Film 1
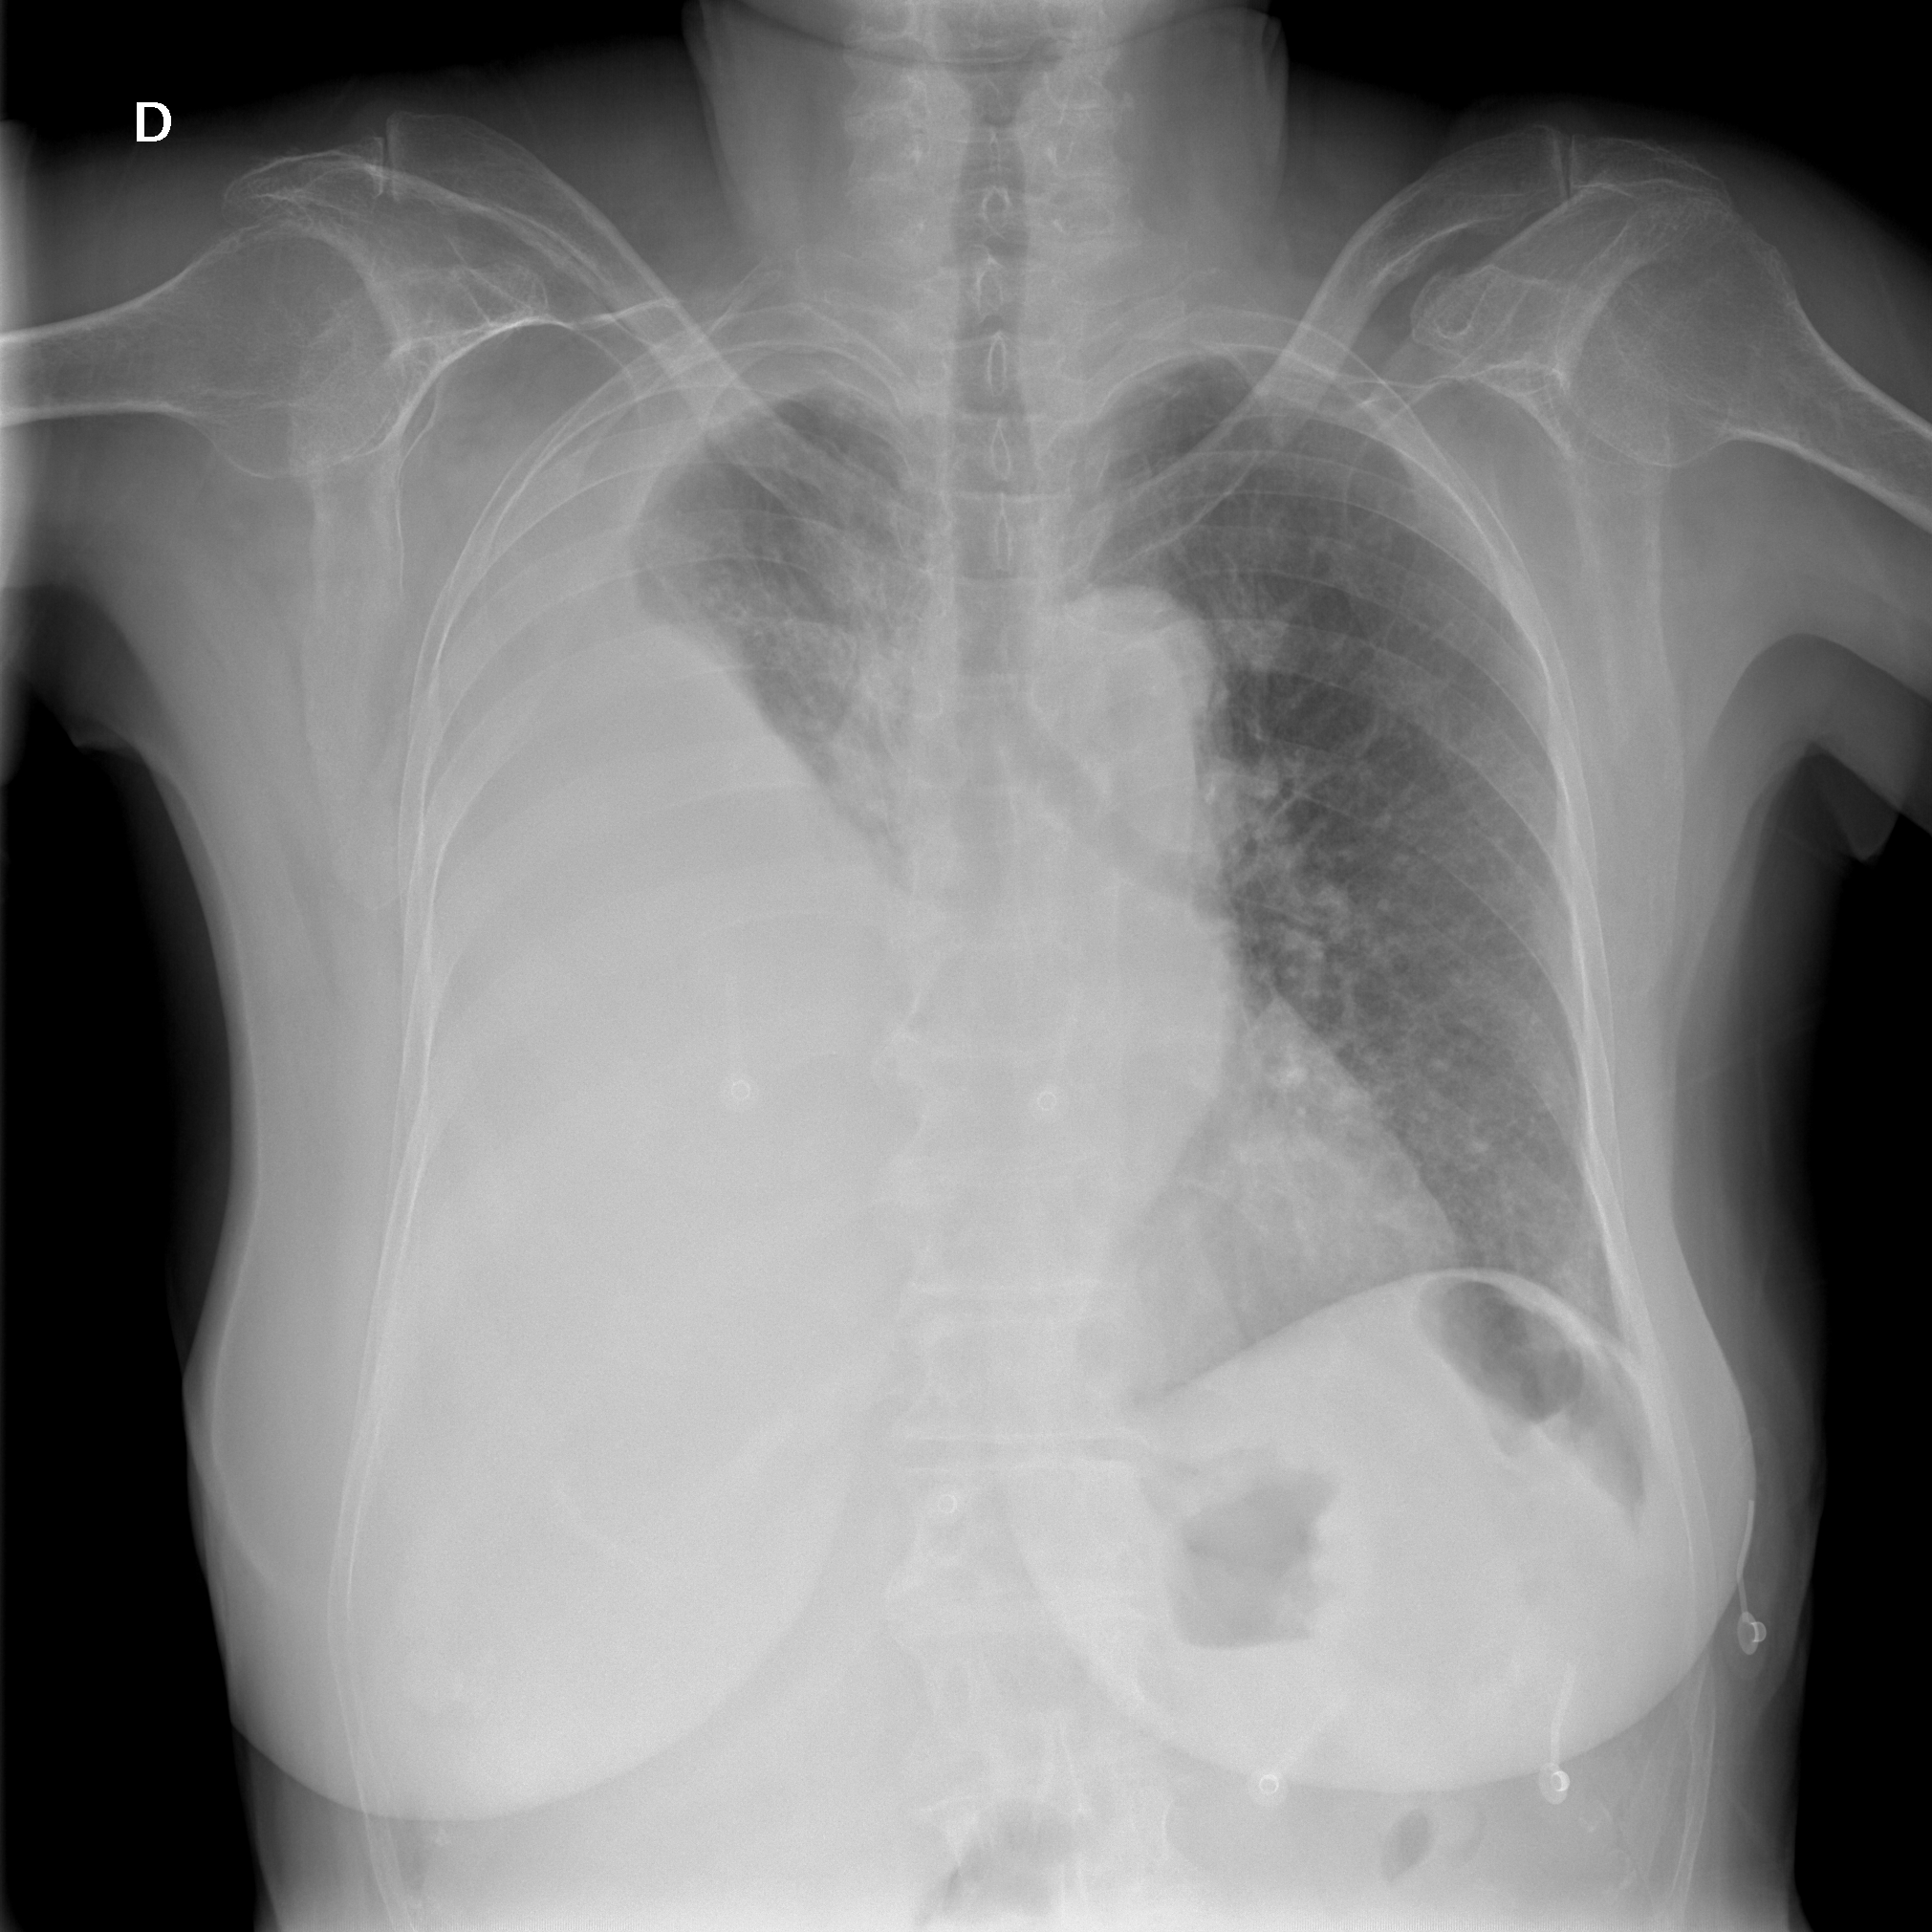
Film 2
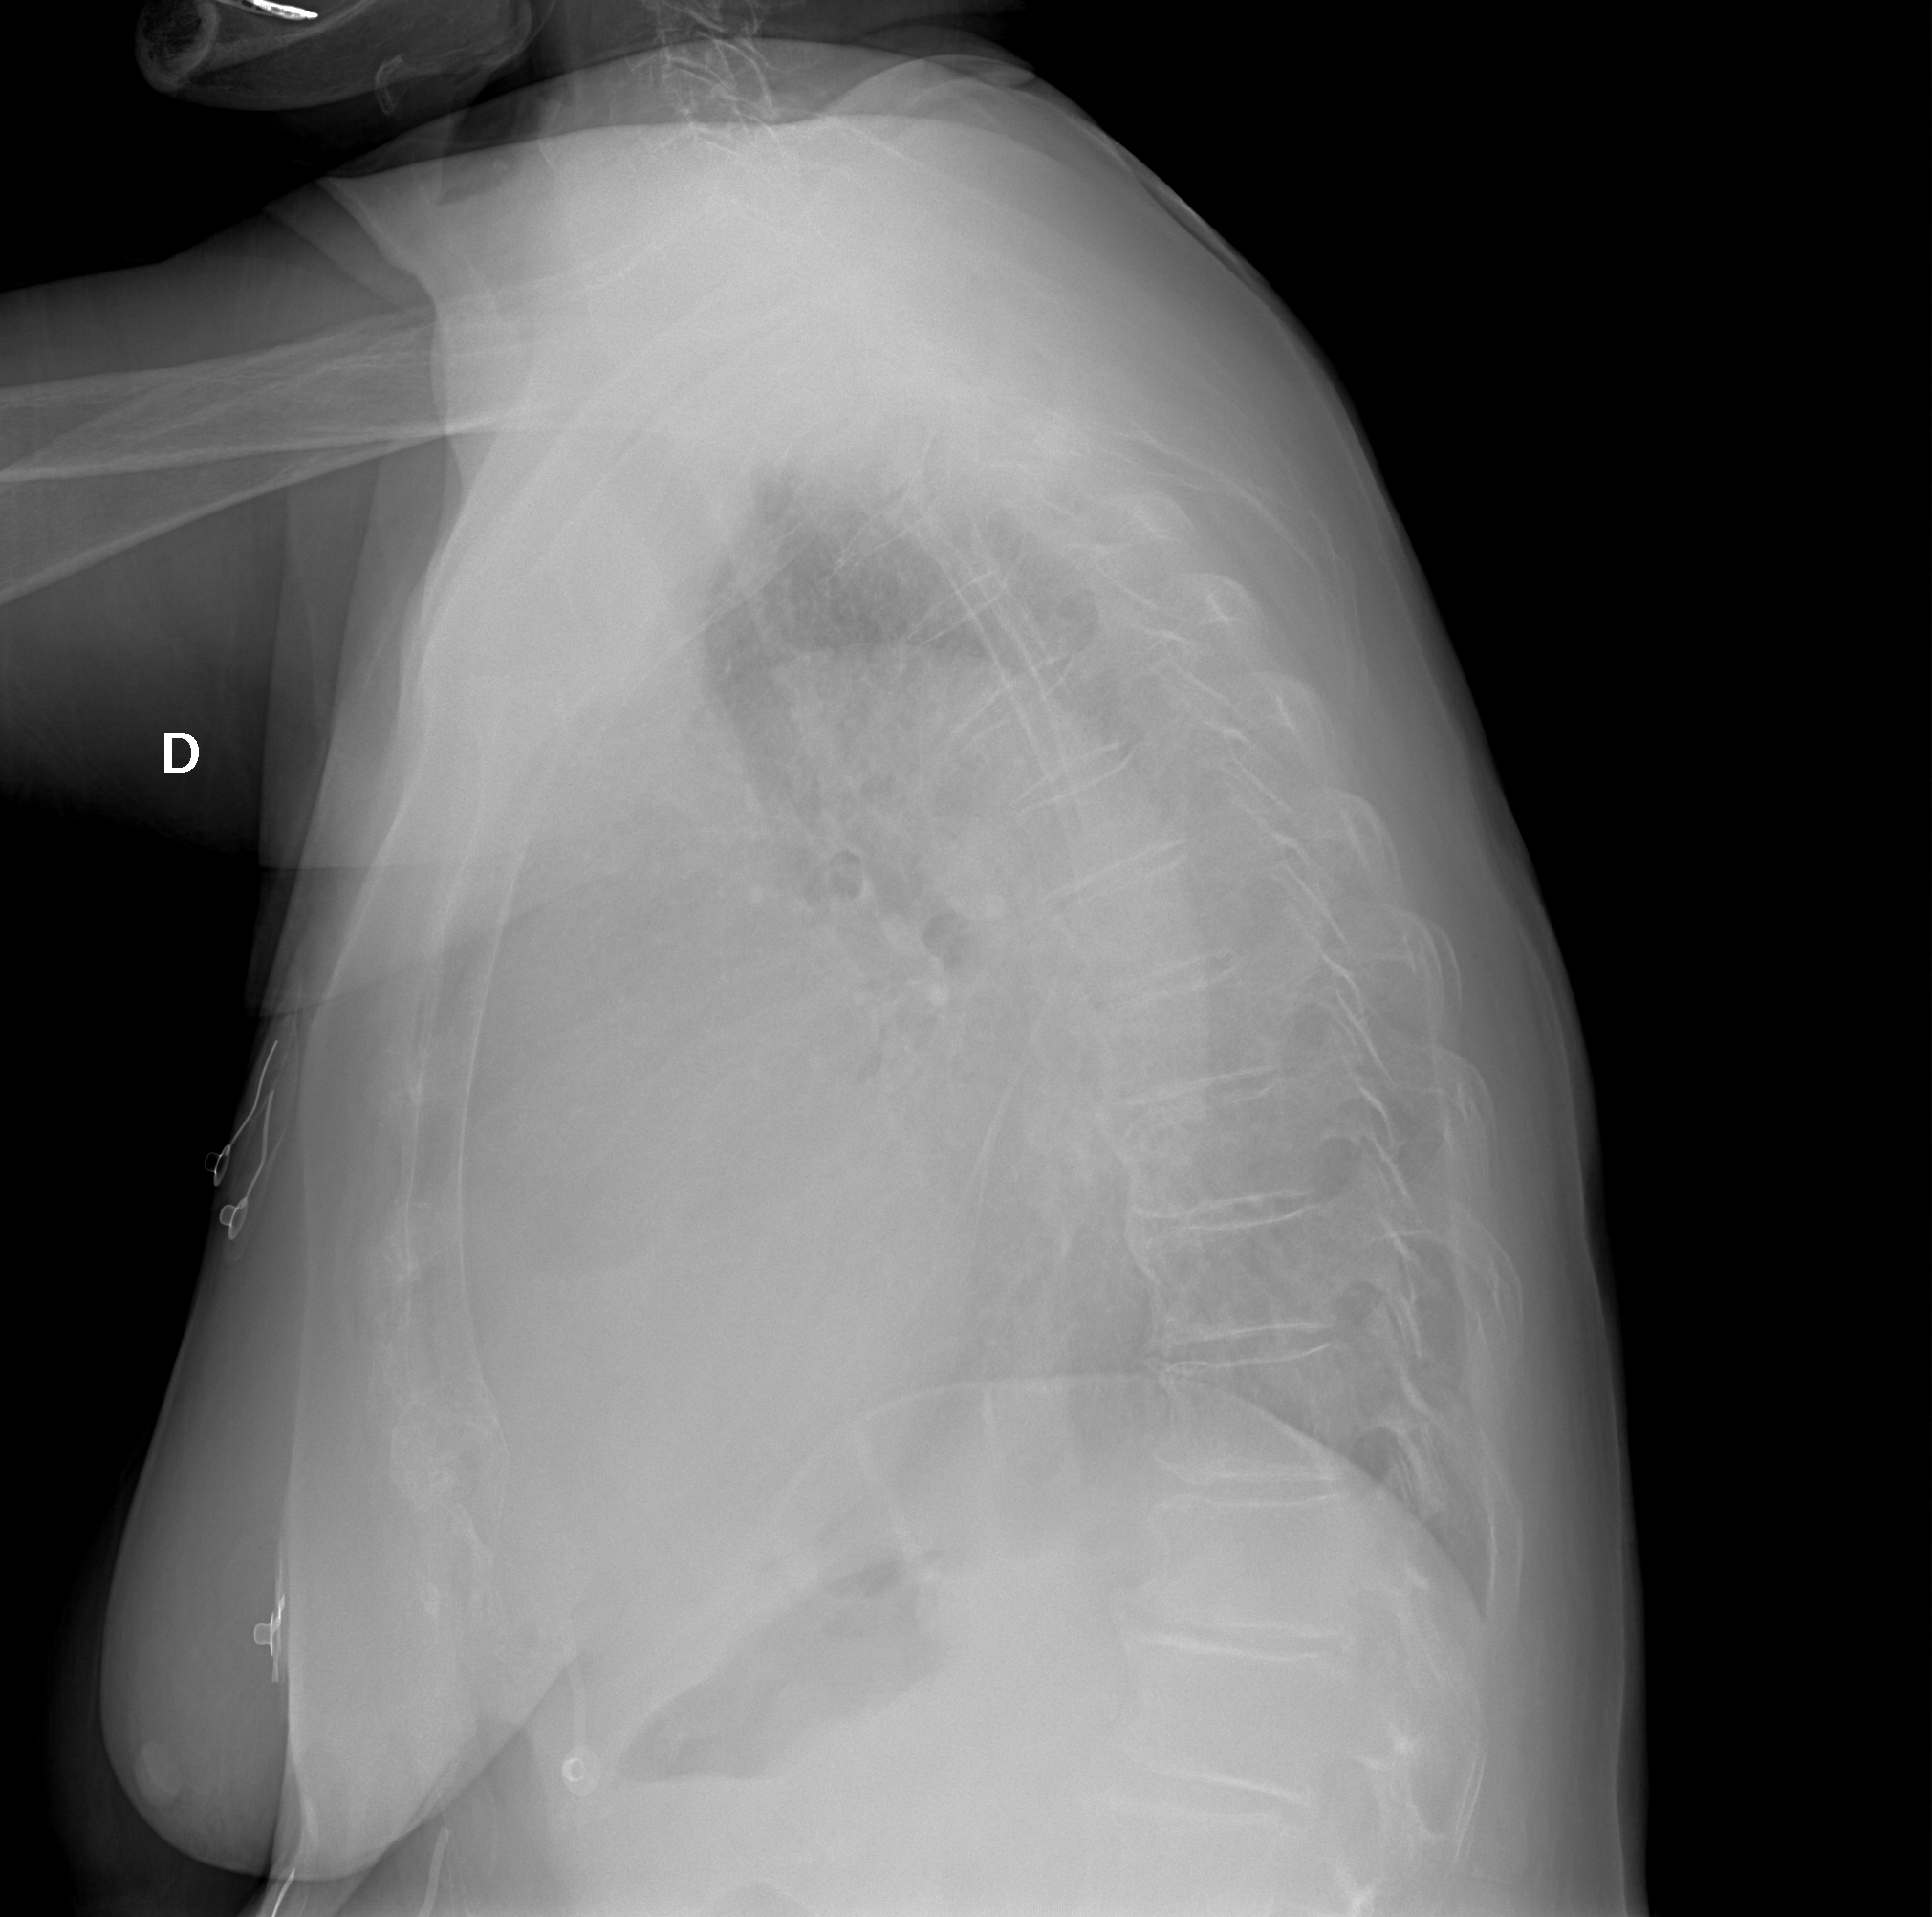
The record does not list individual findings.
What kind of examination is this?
Chest radiographs from one examination: lateral (Film 2).
Laboratory testing of a nasopharyngeal swab was negative for SARS-CoV-2.
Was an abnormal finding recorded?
Yes. The examination was labelled abnormal.